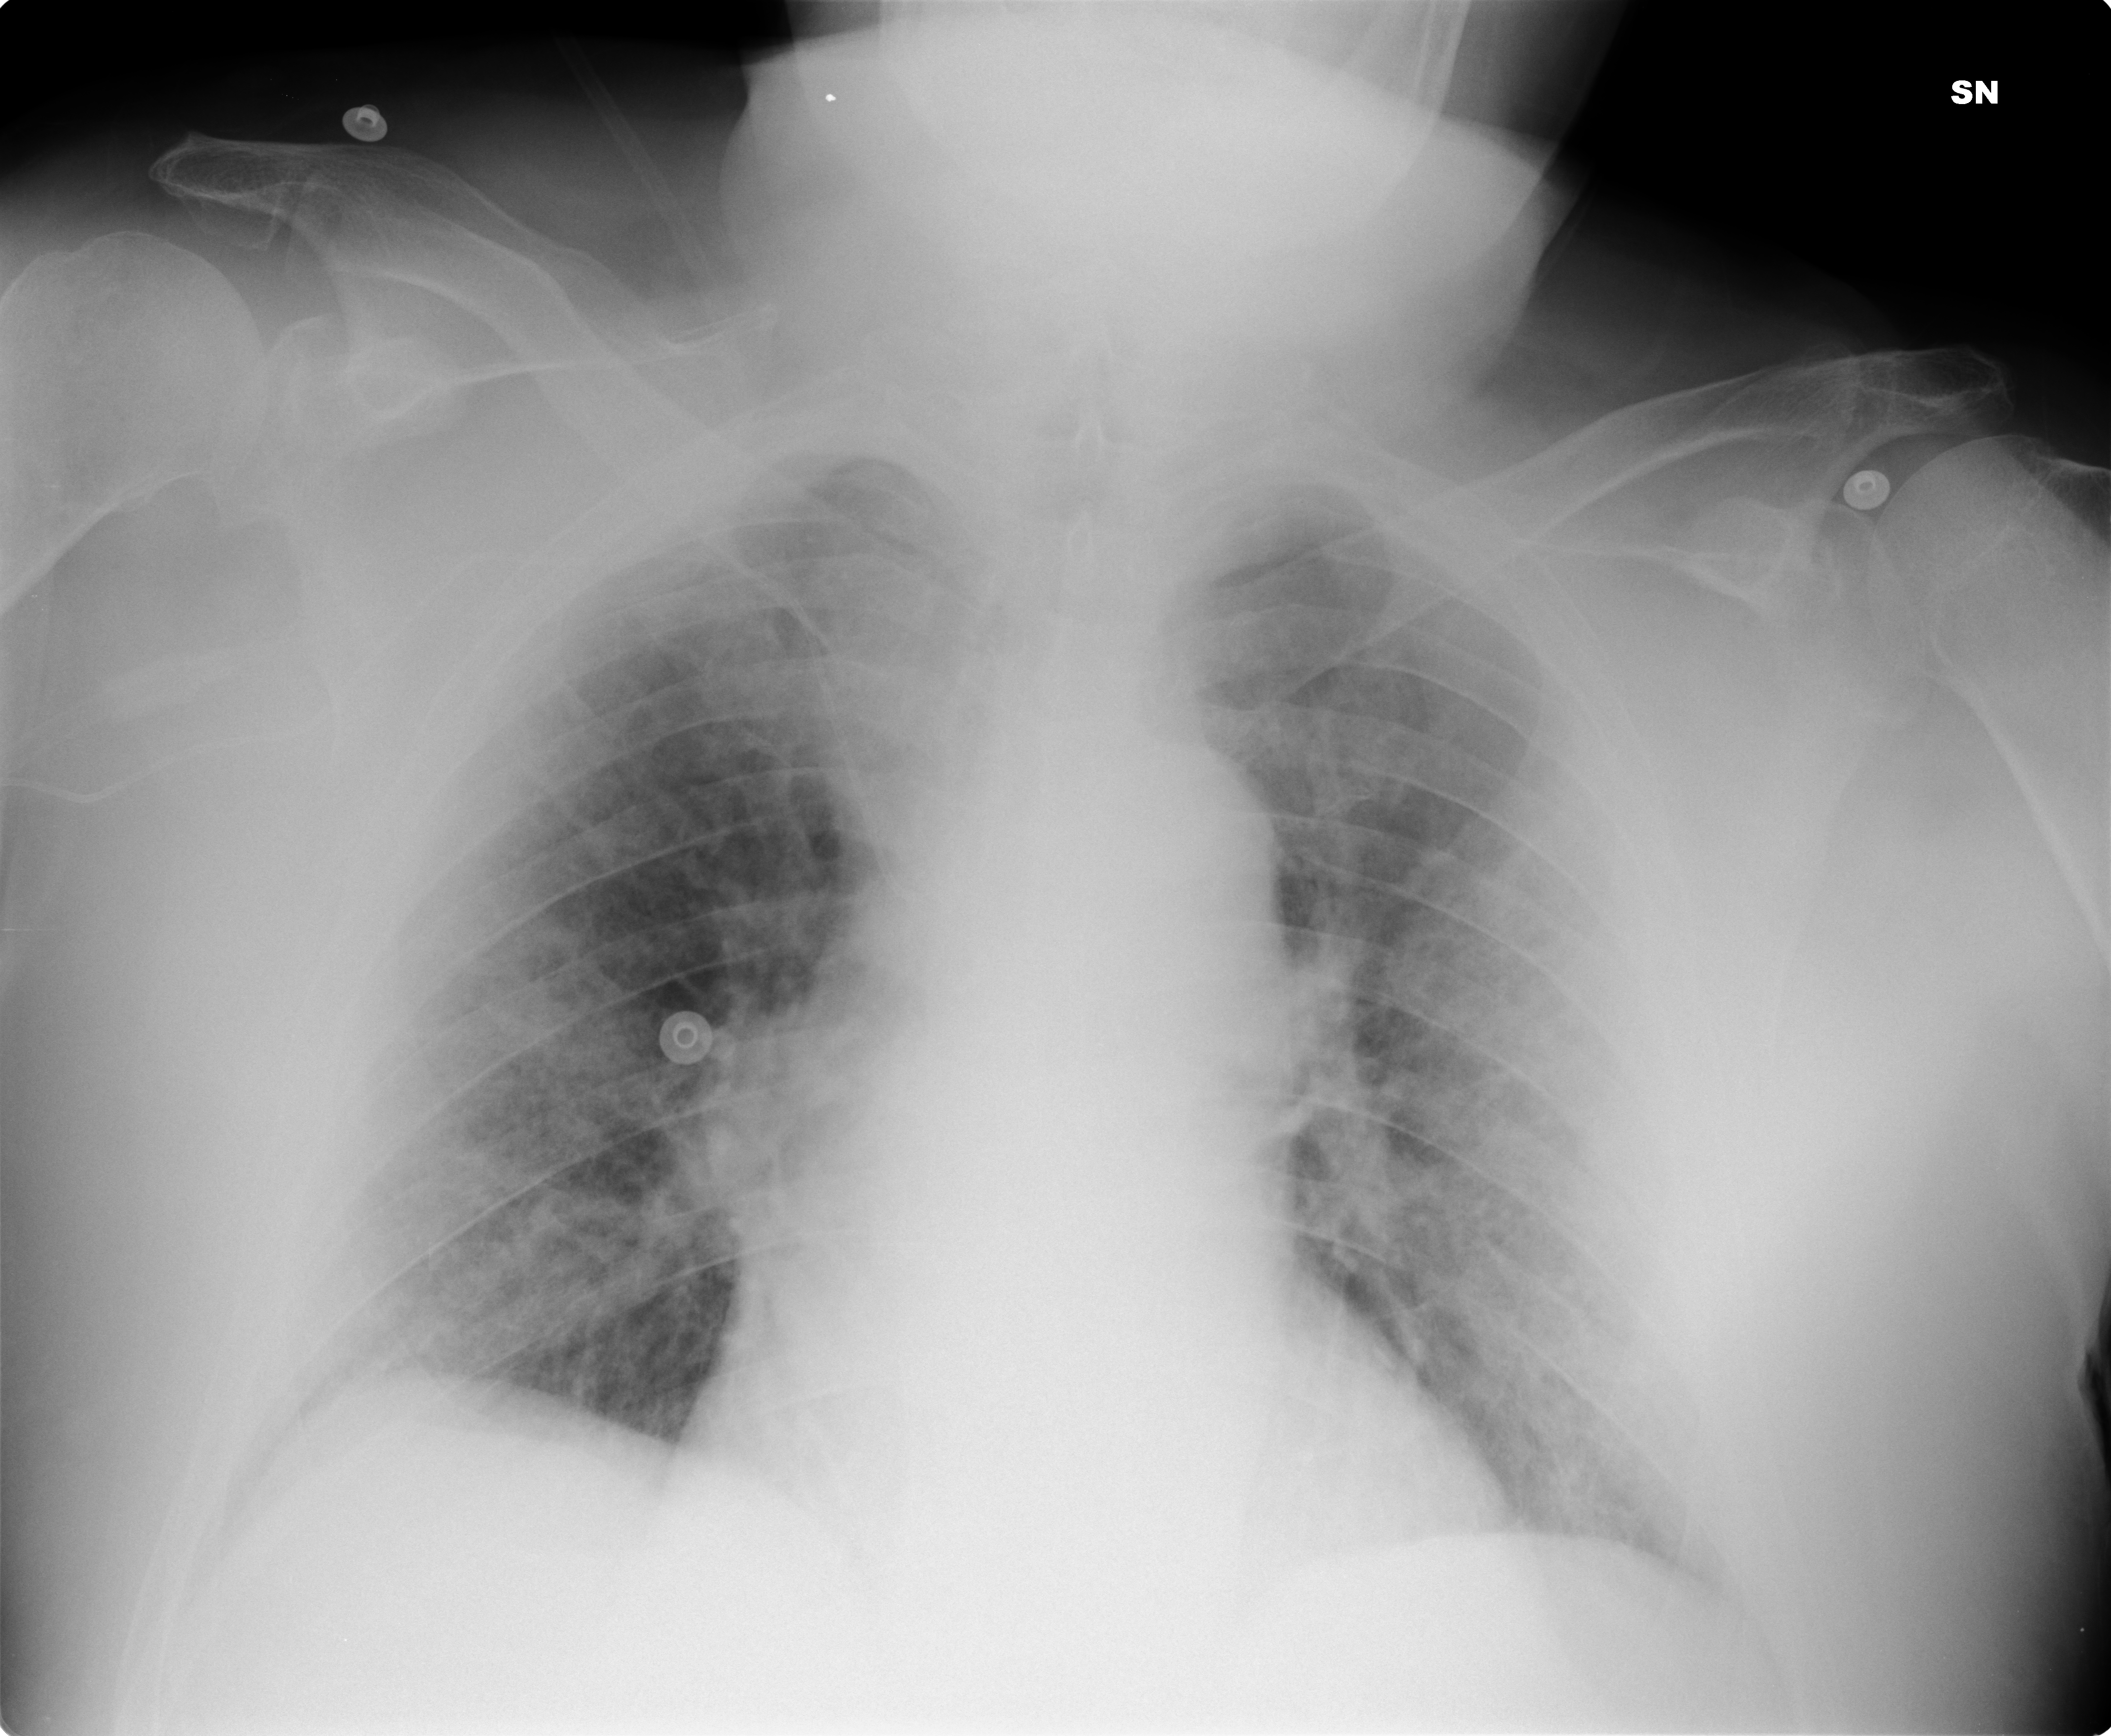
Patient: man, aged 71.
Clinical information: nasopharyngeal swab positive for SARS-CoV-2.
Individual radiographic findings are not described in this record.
Chest X-ray (CXR).
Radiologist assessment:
Abnormal (finding recorded).